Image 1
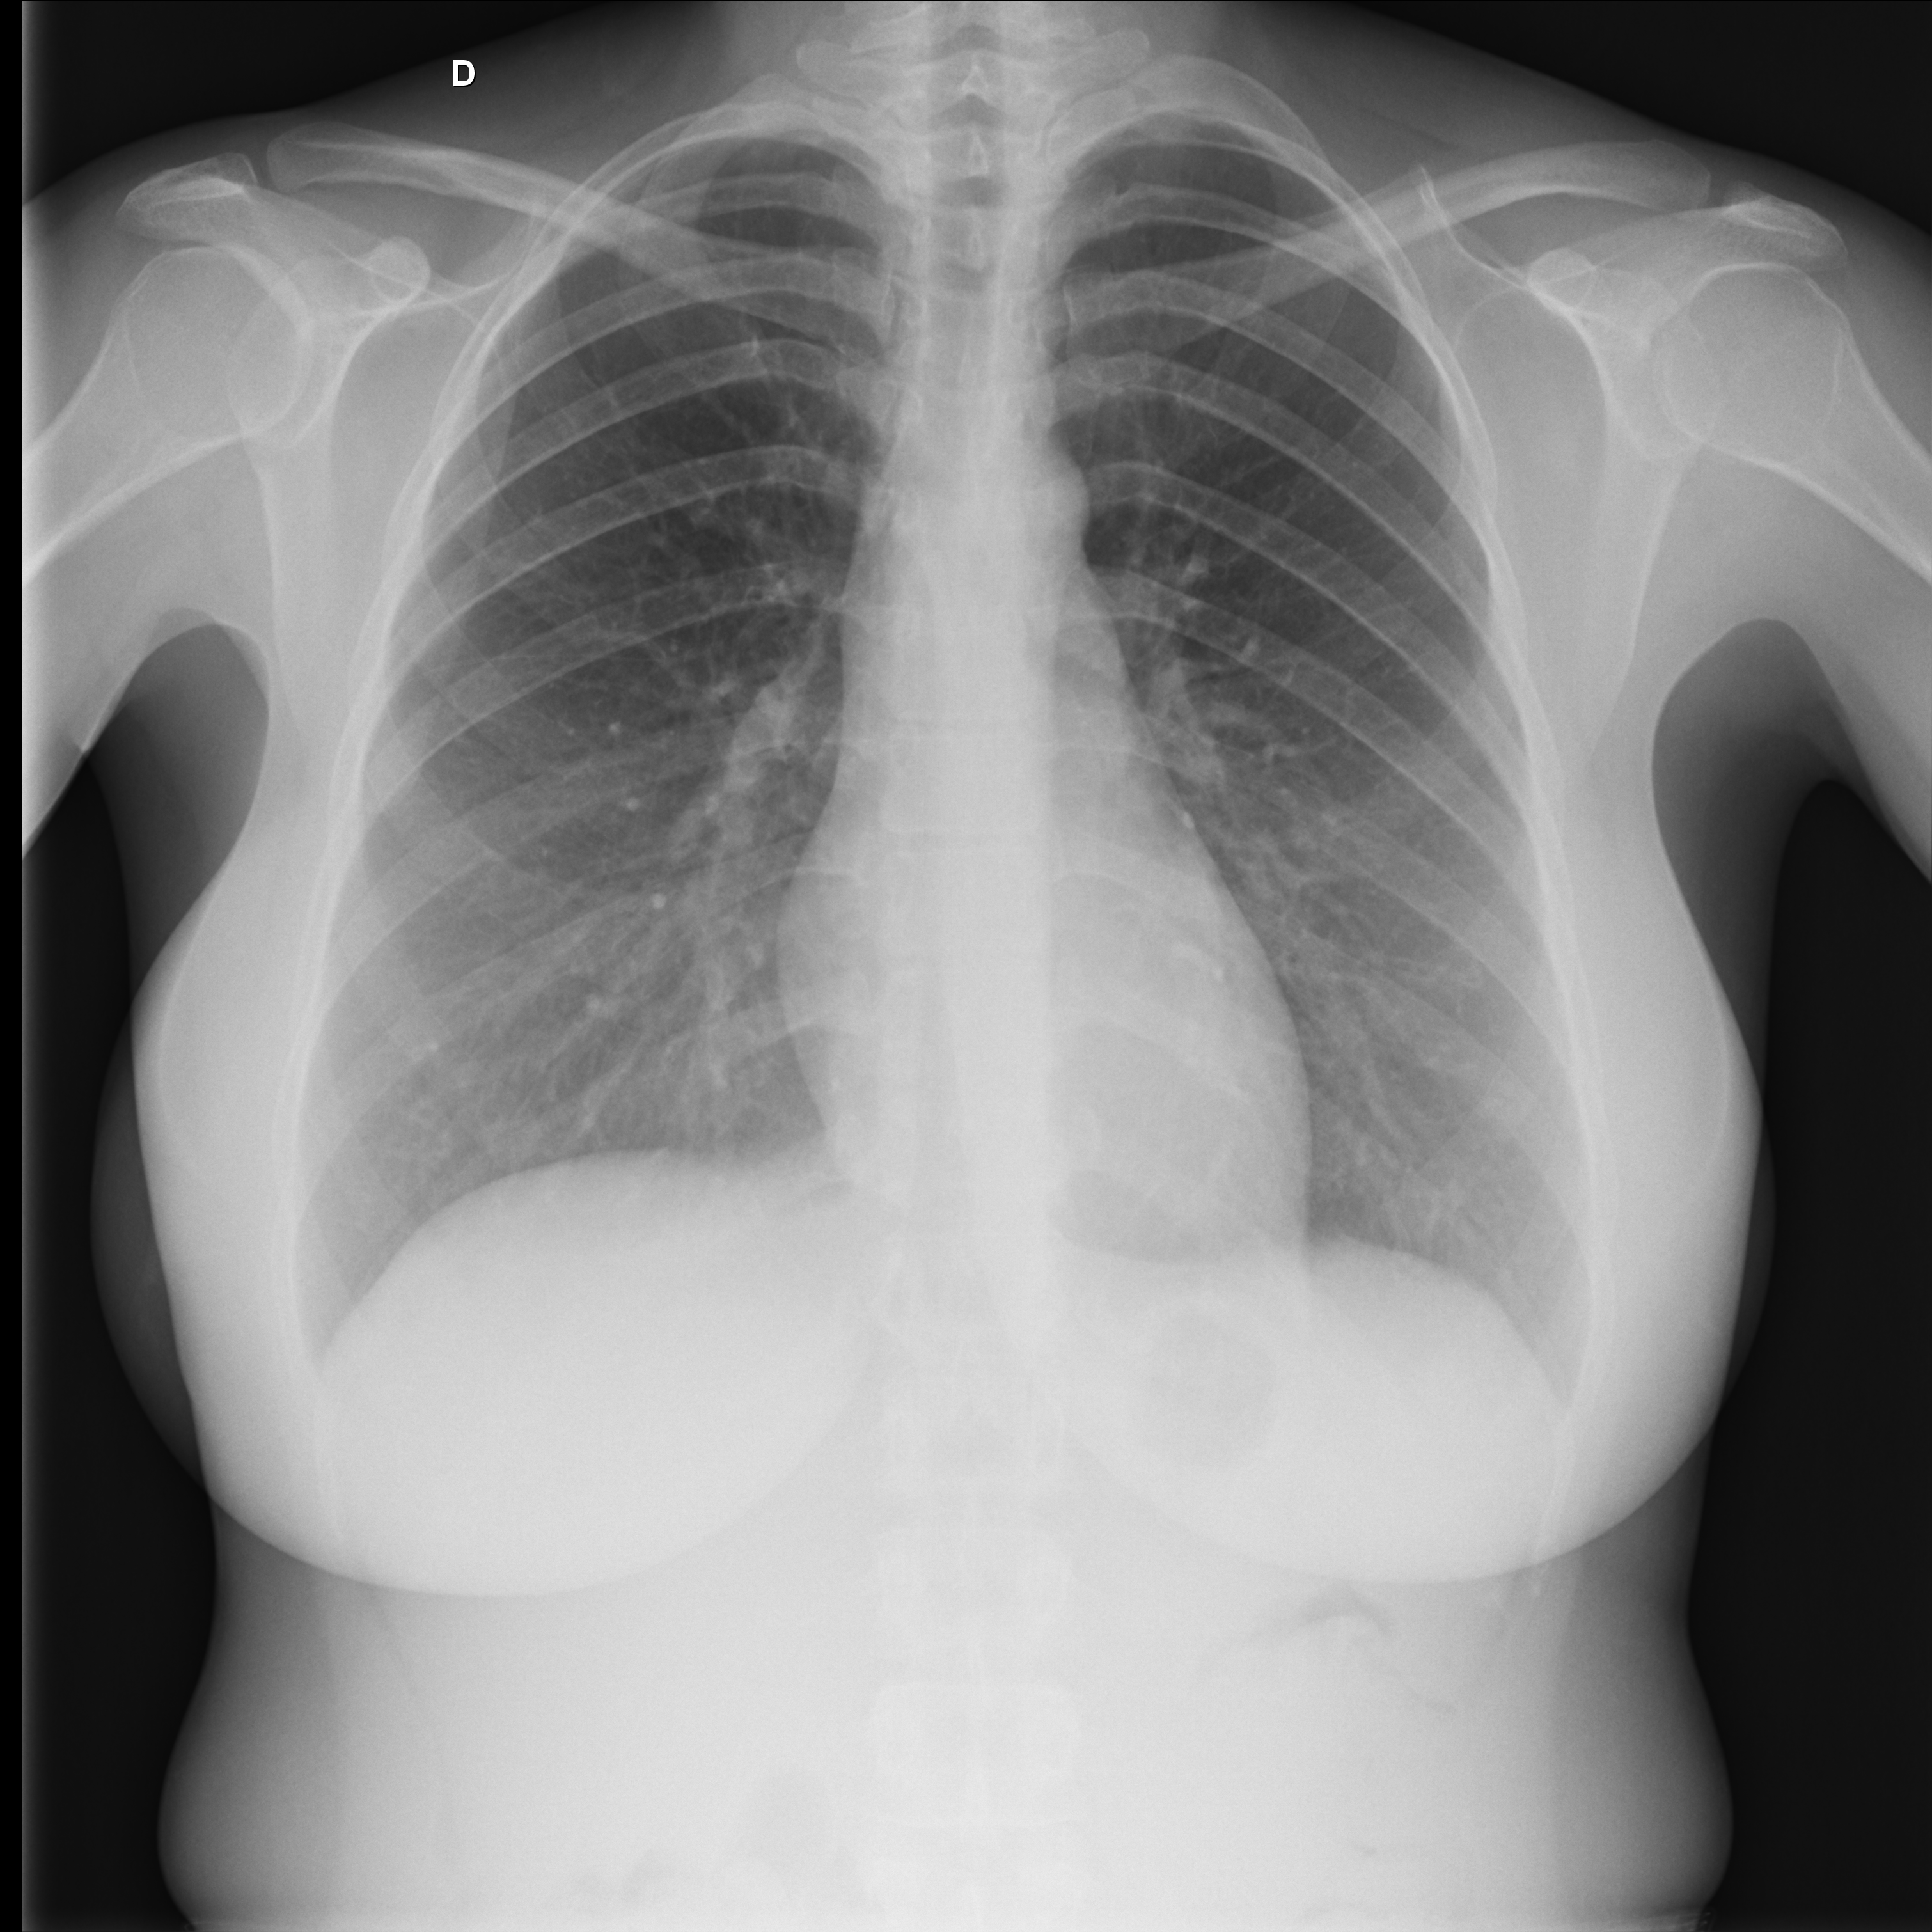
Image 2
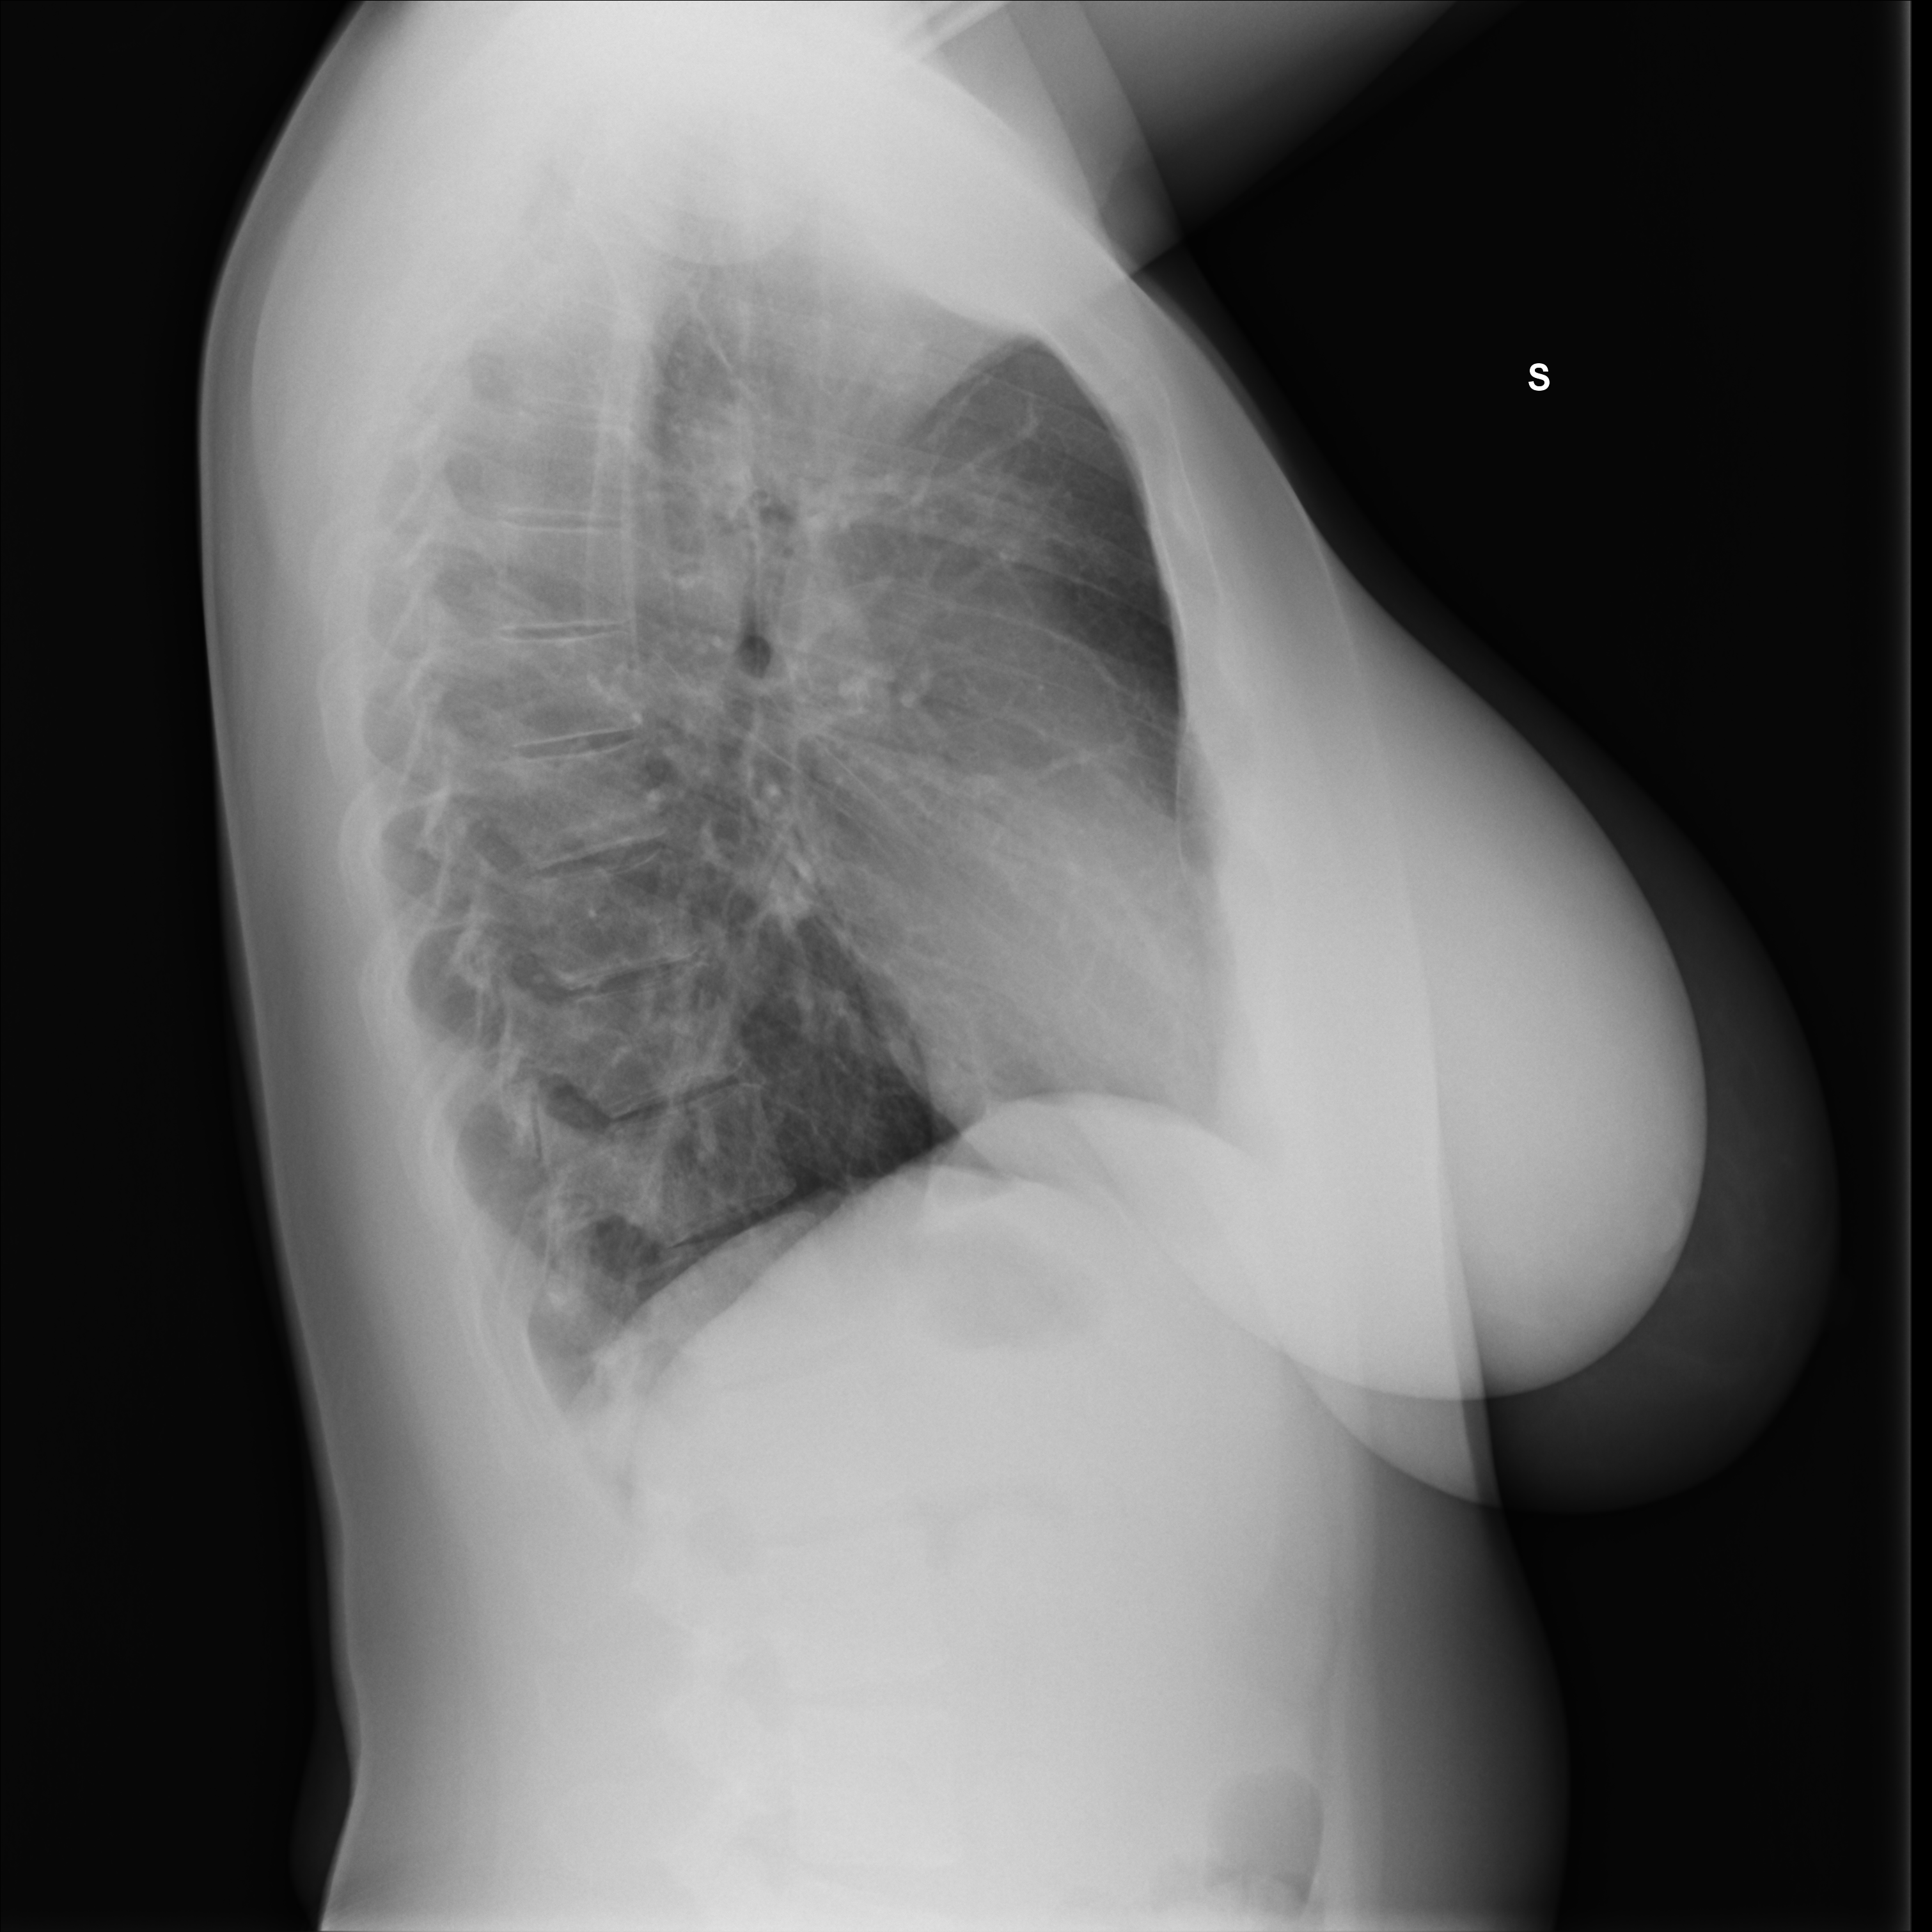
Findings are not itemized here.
Chest X-ray, two images: PA (Image 1), lateral (Image 2).
The patient tested negative for COVID-19 on a nasopharyngeal swab.
According to the record, there is no apparent lung pathology.